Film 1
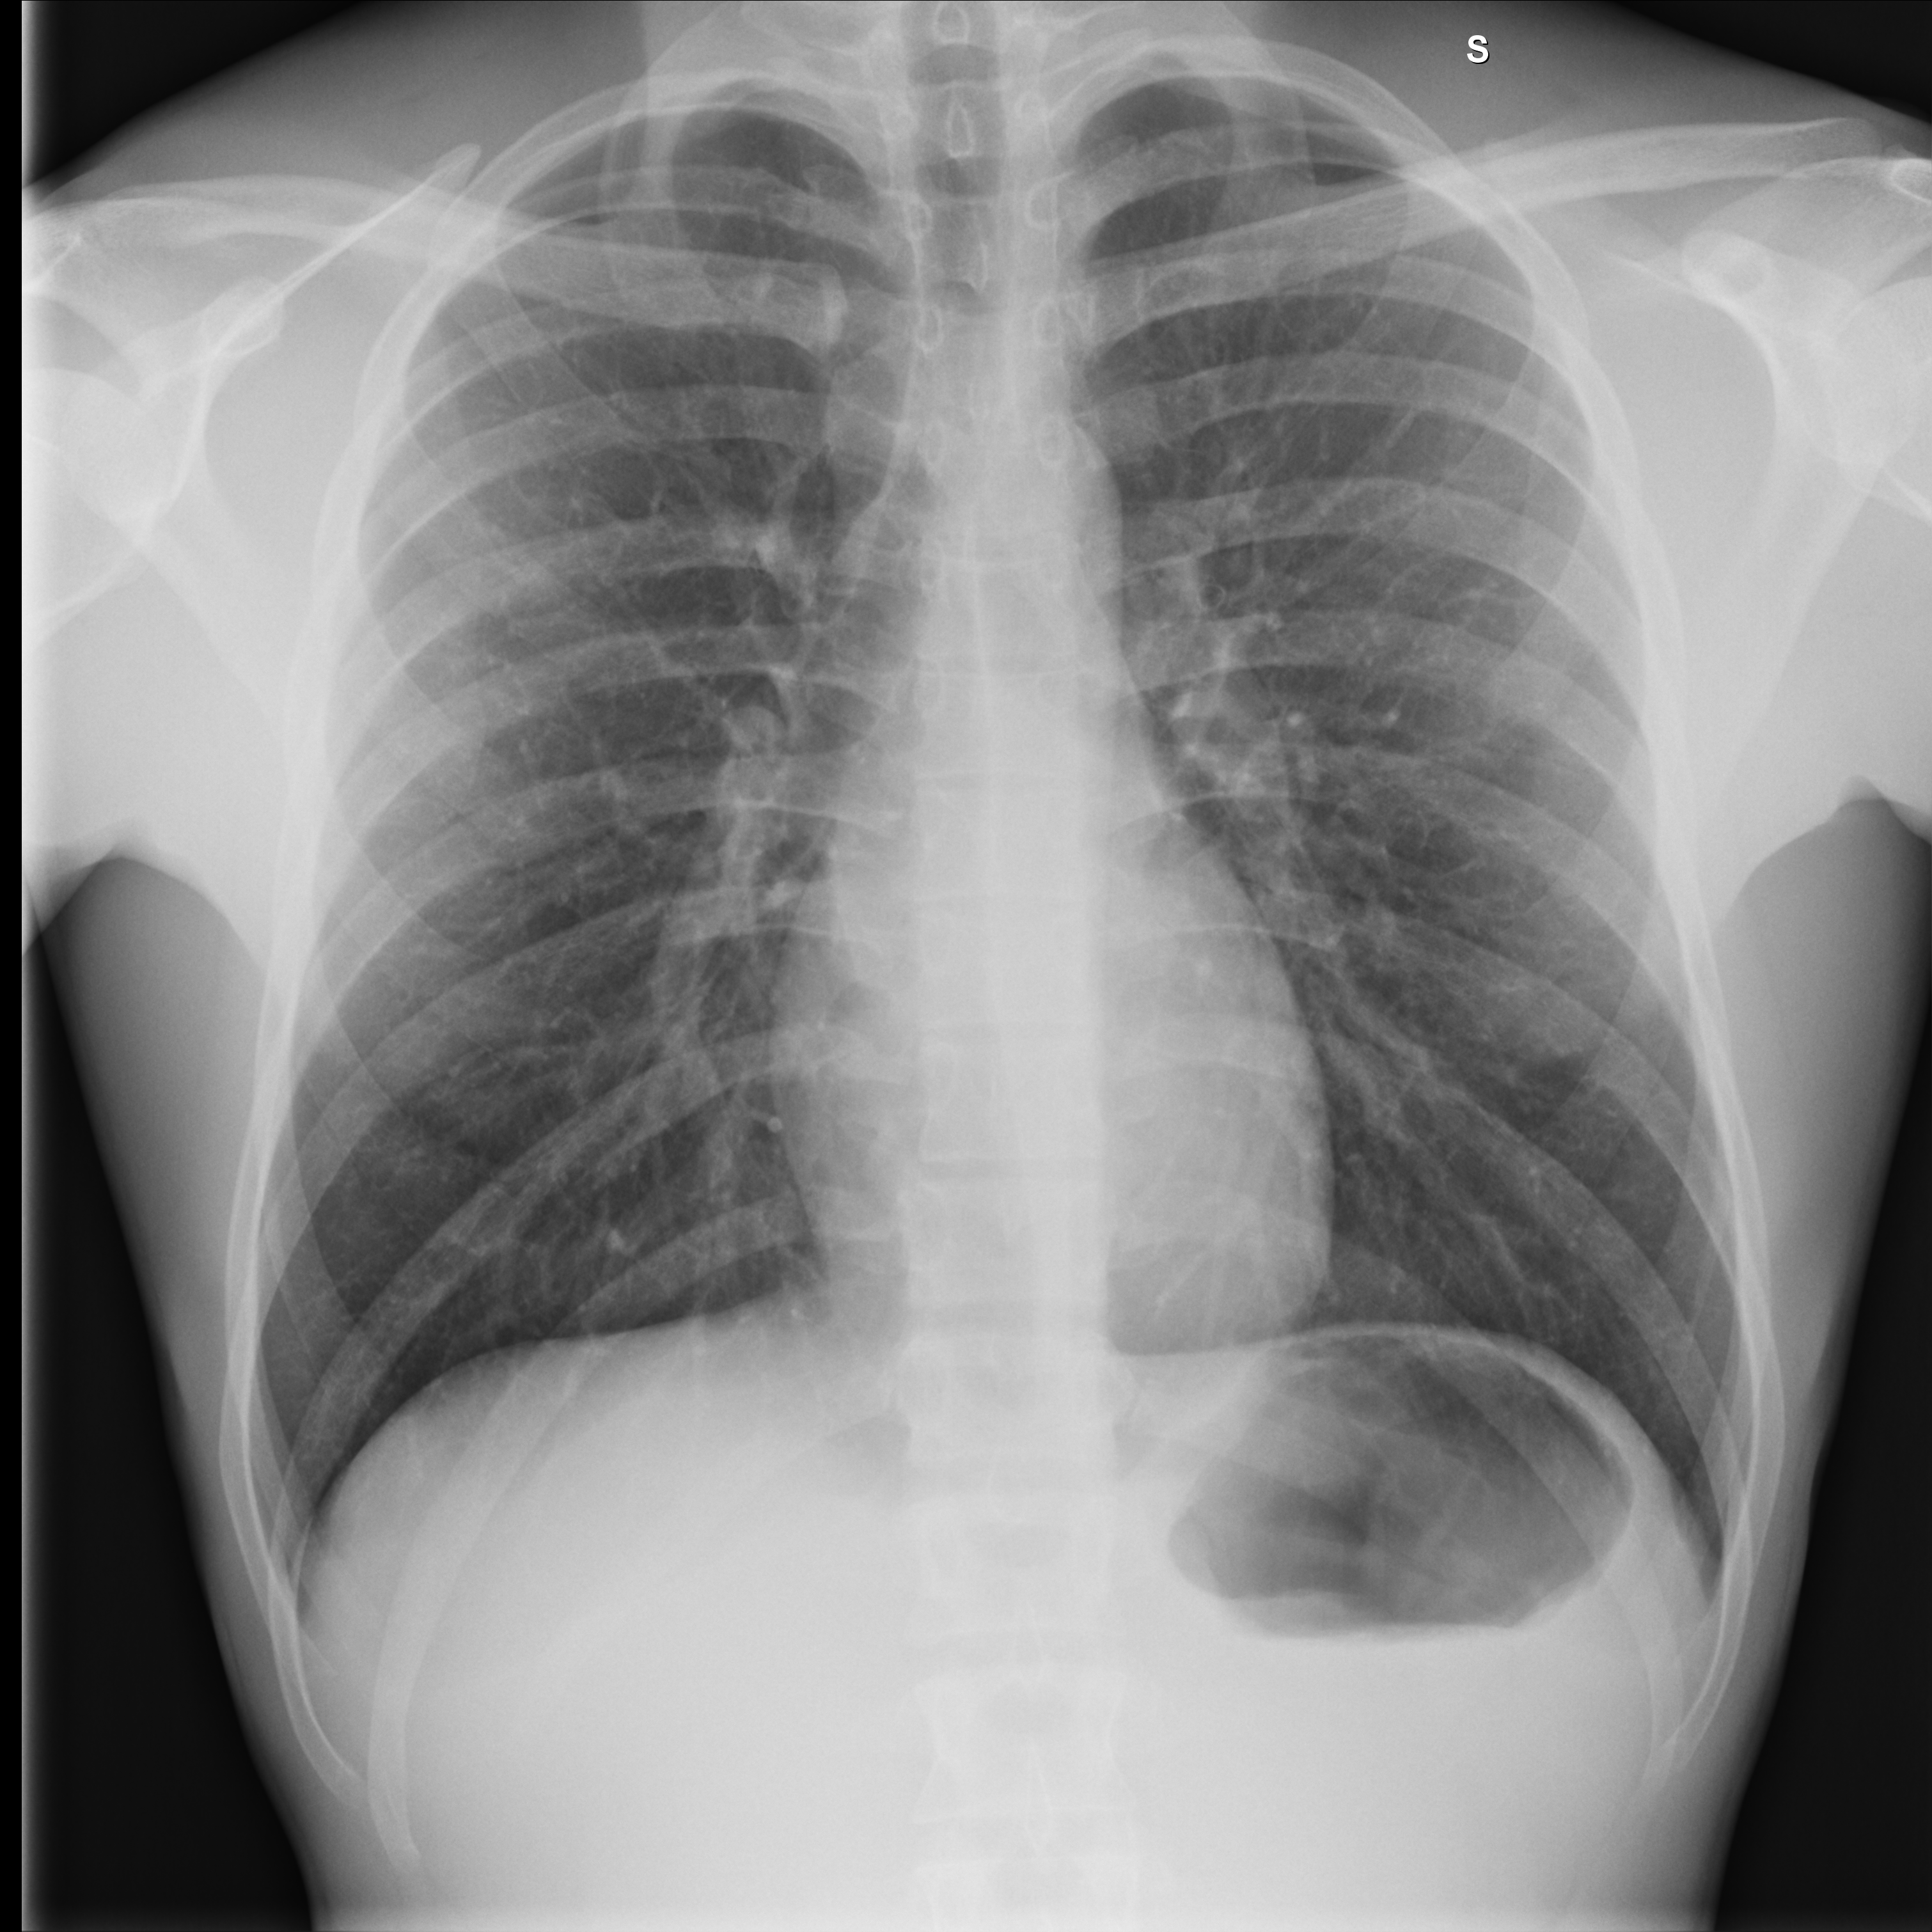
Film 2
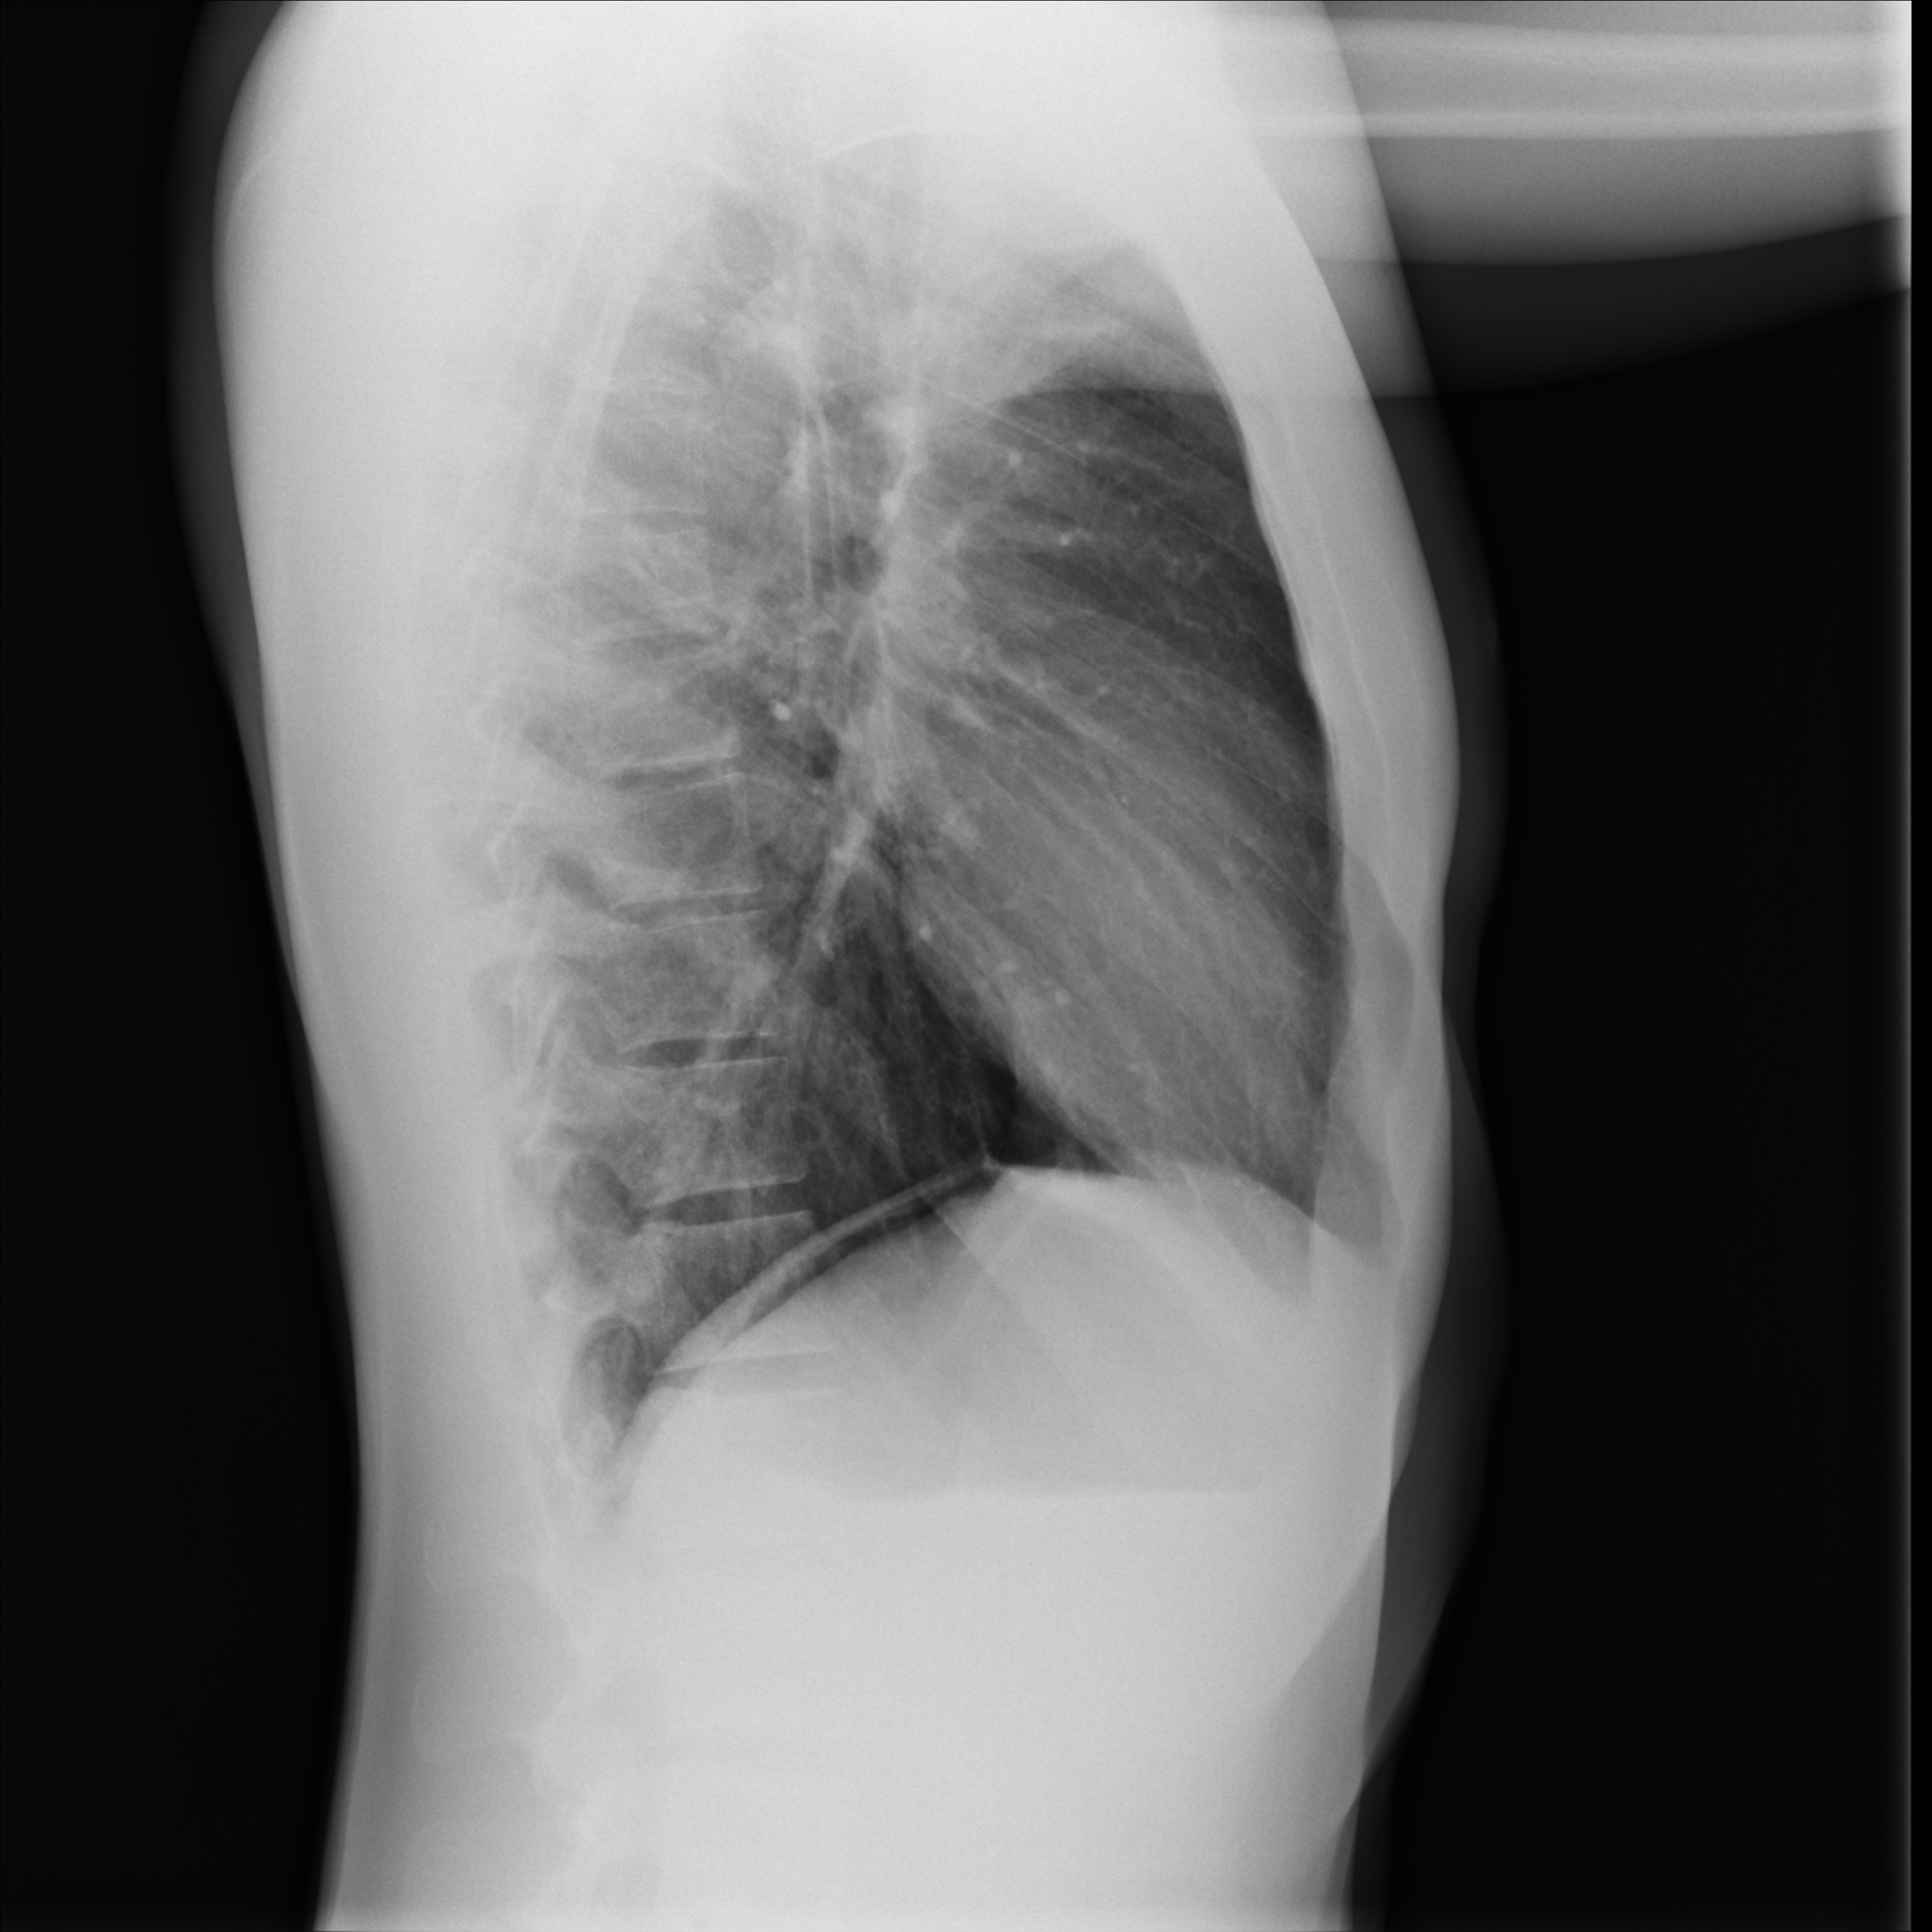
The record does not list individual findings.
Two chest films of the same patient: PA (Film 1), lateral (Film 2).
The patient tested negative for COVID-19 on a nasopharyngeal swab.
No apparent lung pathology was recorded.